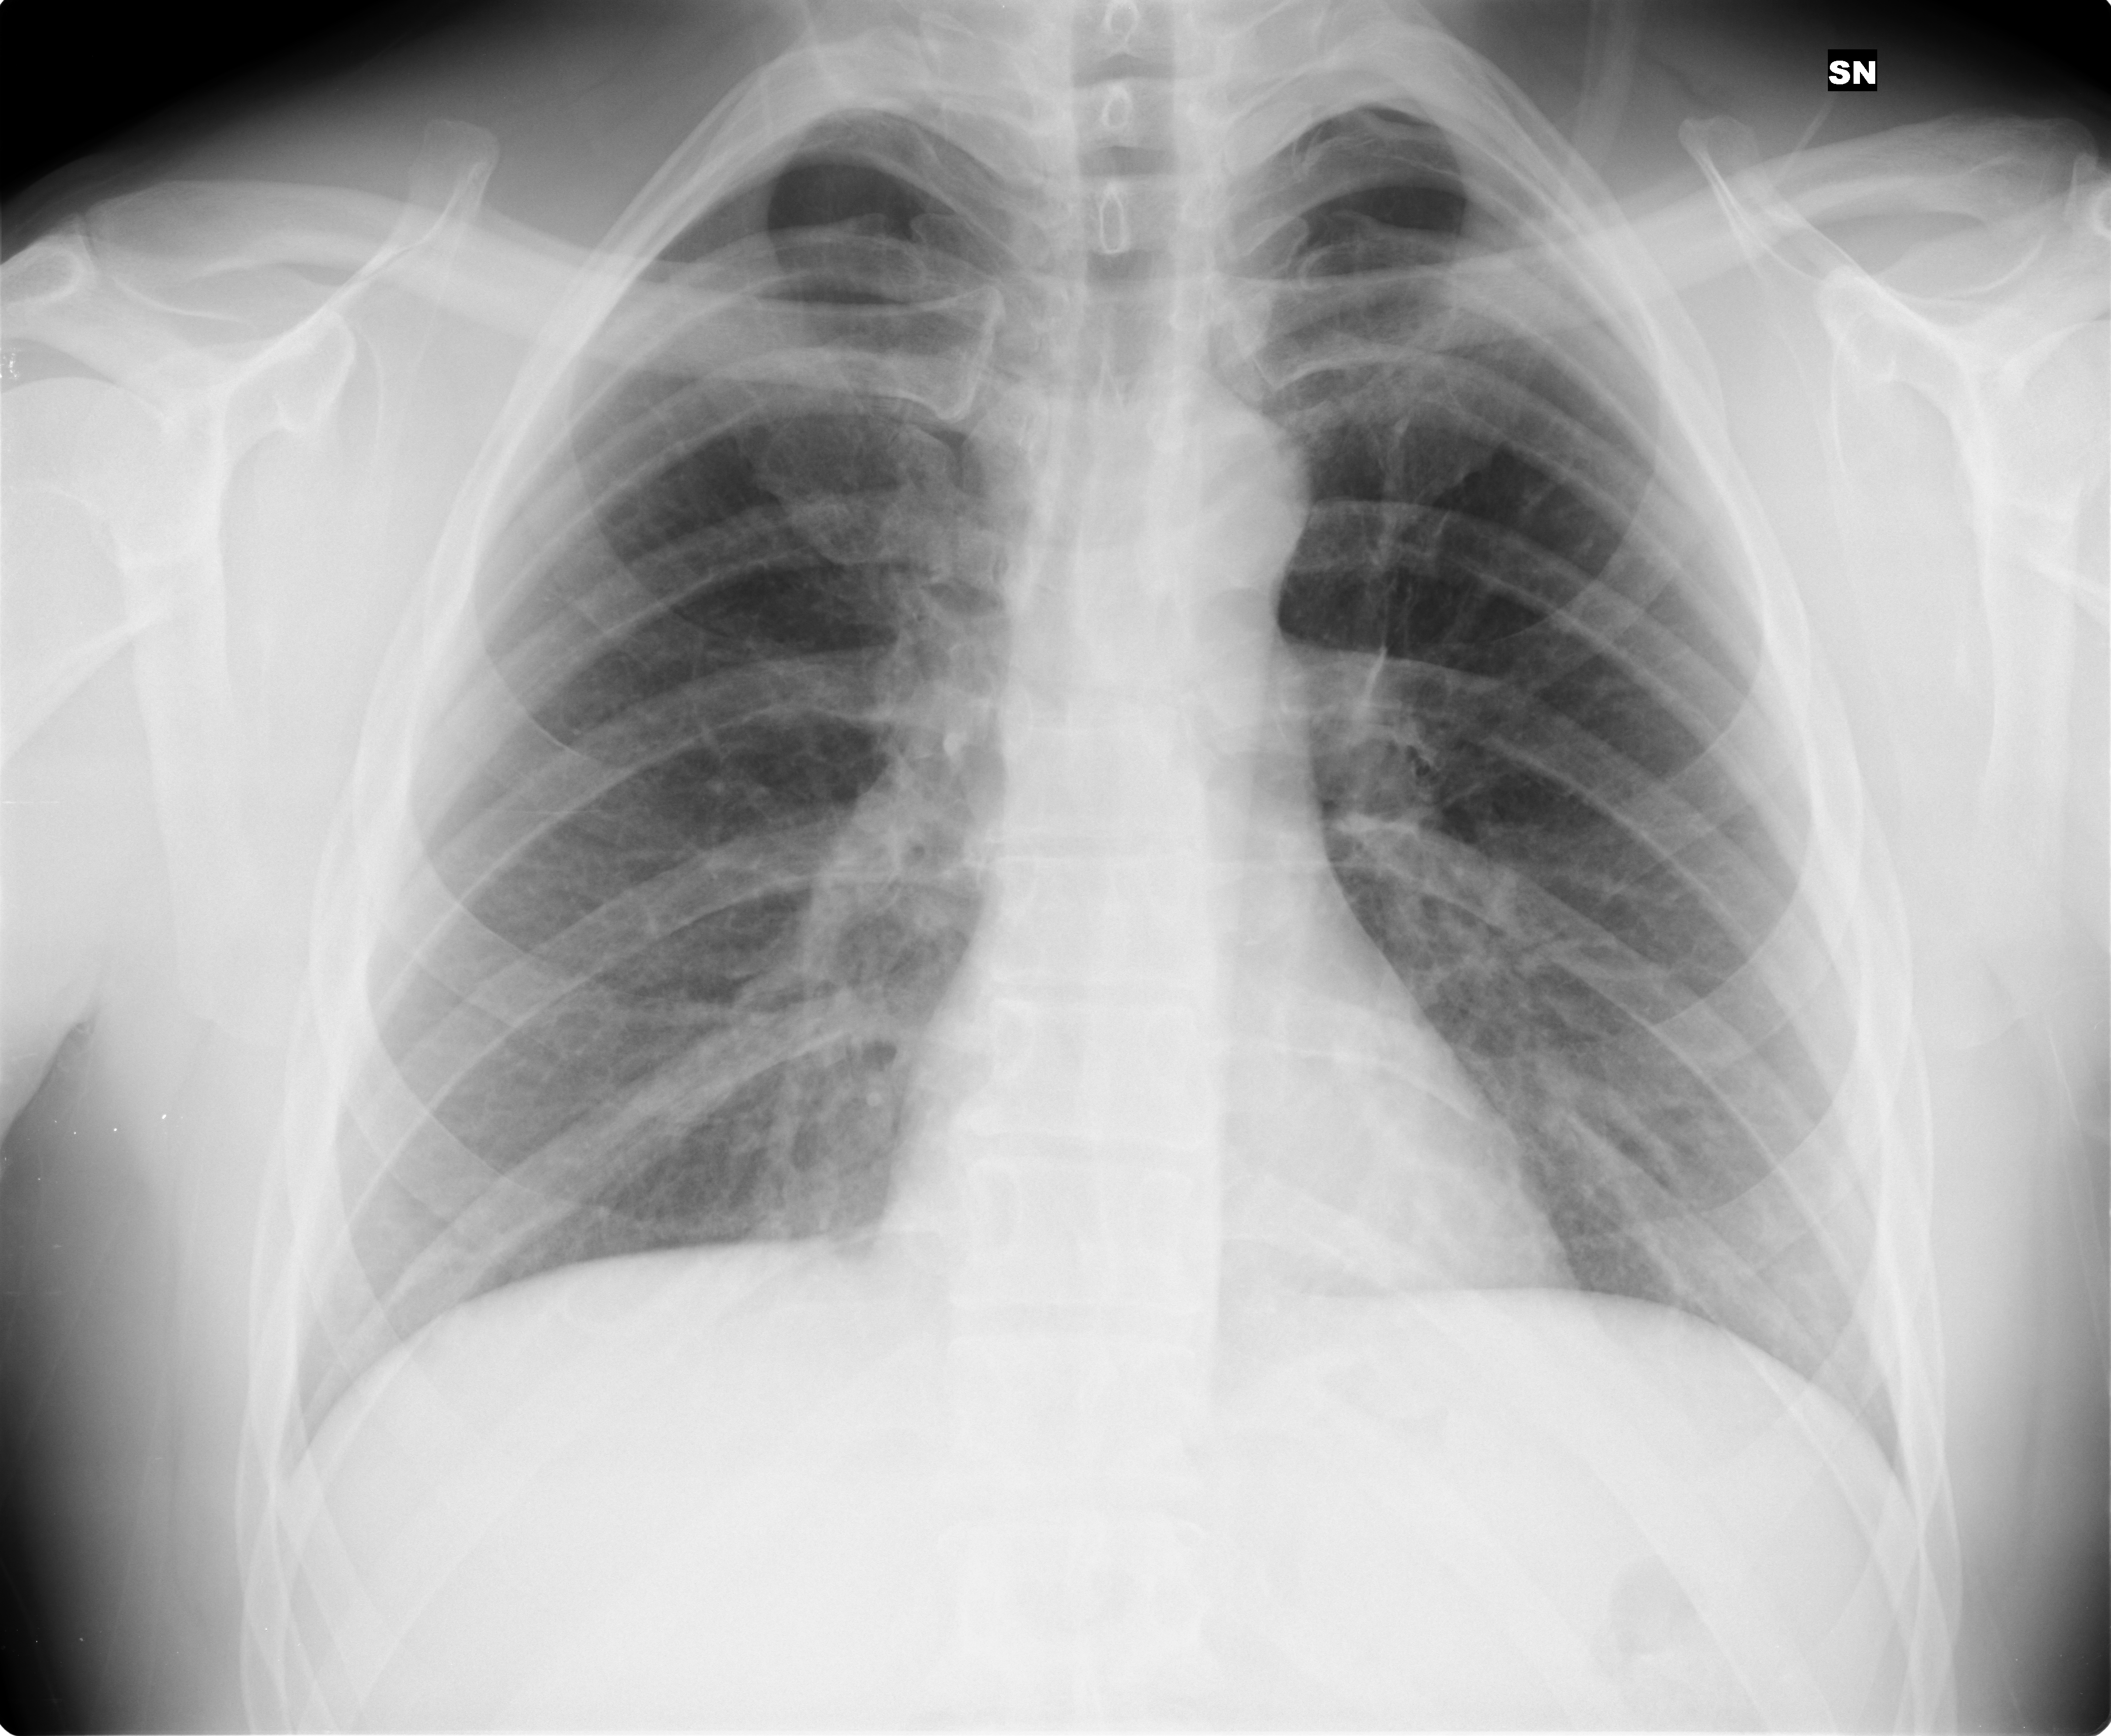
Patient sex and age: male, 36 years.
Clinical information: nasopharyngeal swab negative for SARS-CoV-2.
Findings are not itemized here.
Plain film of the chest.
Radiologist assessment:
No apparent lung finding recorded.